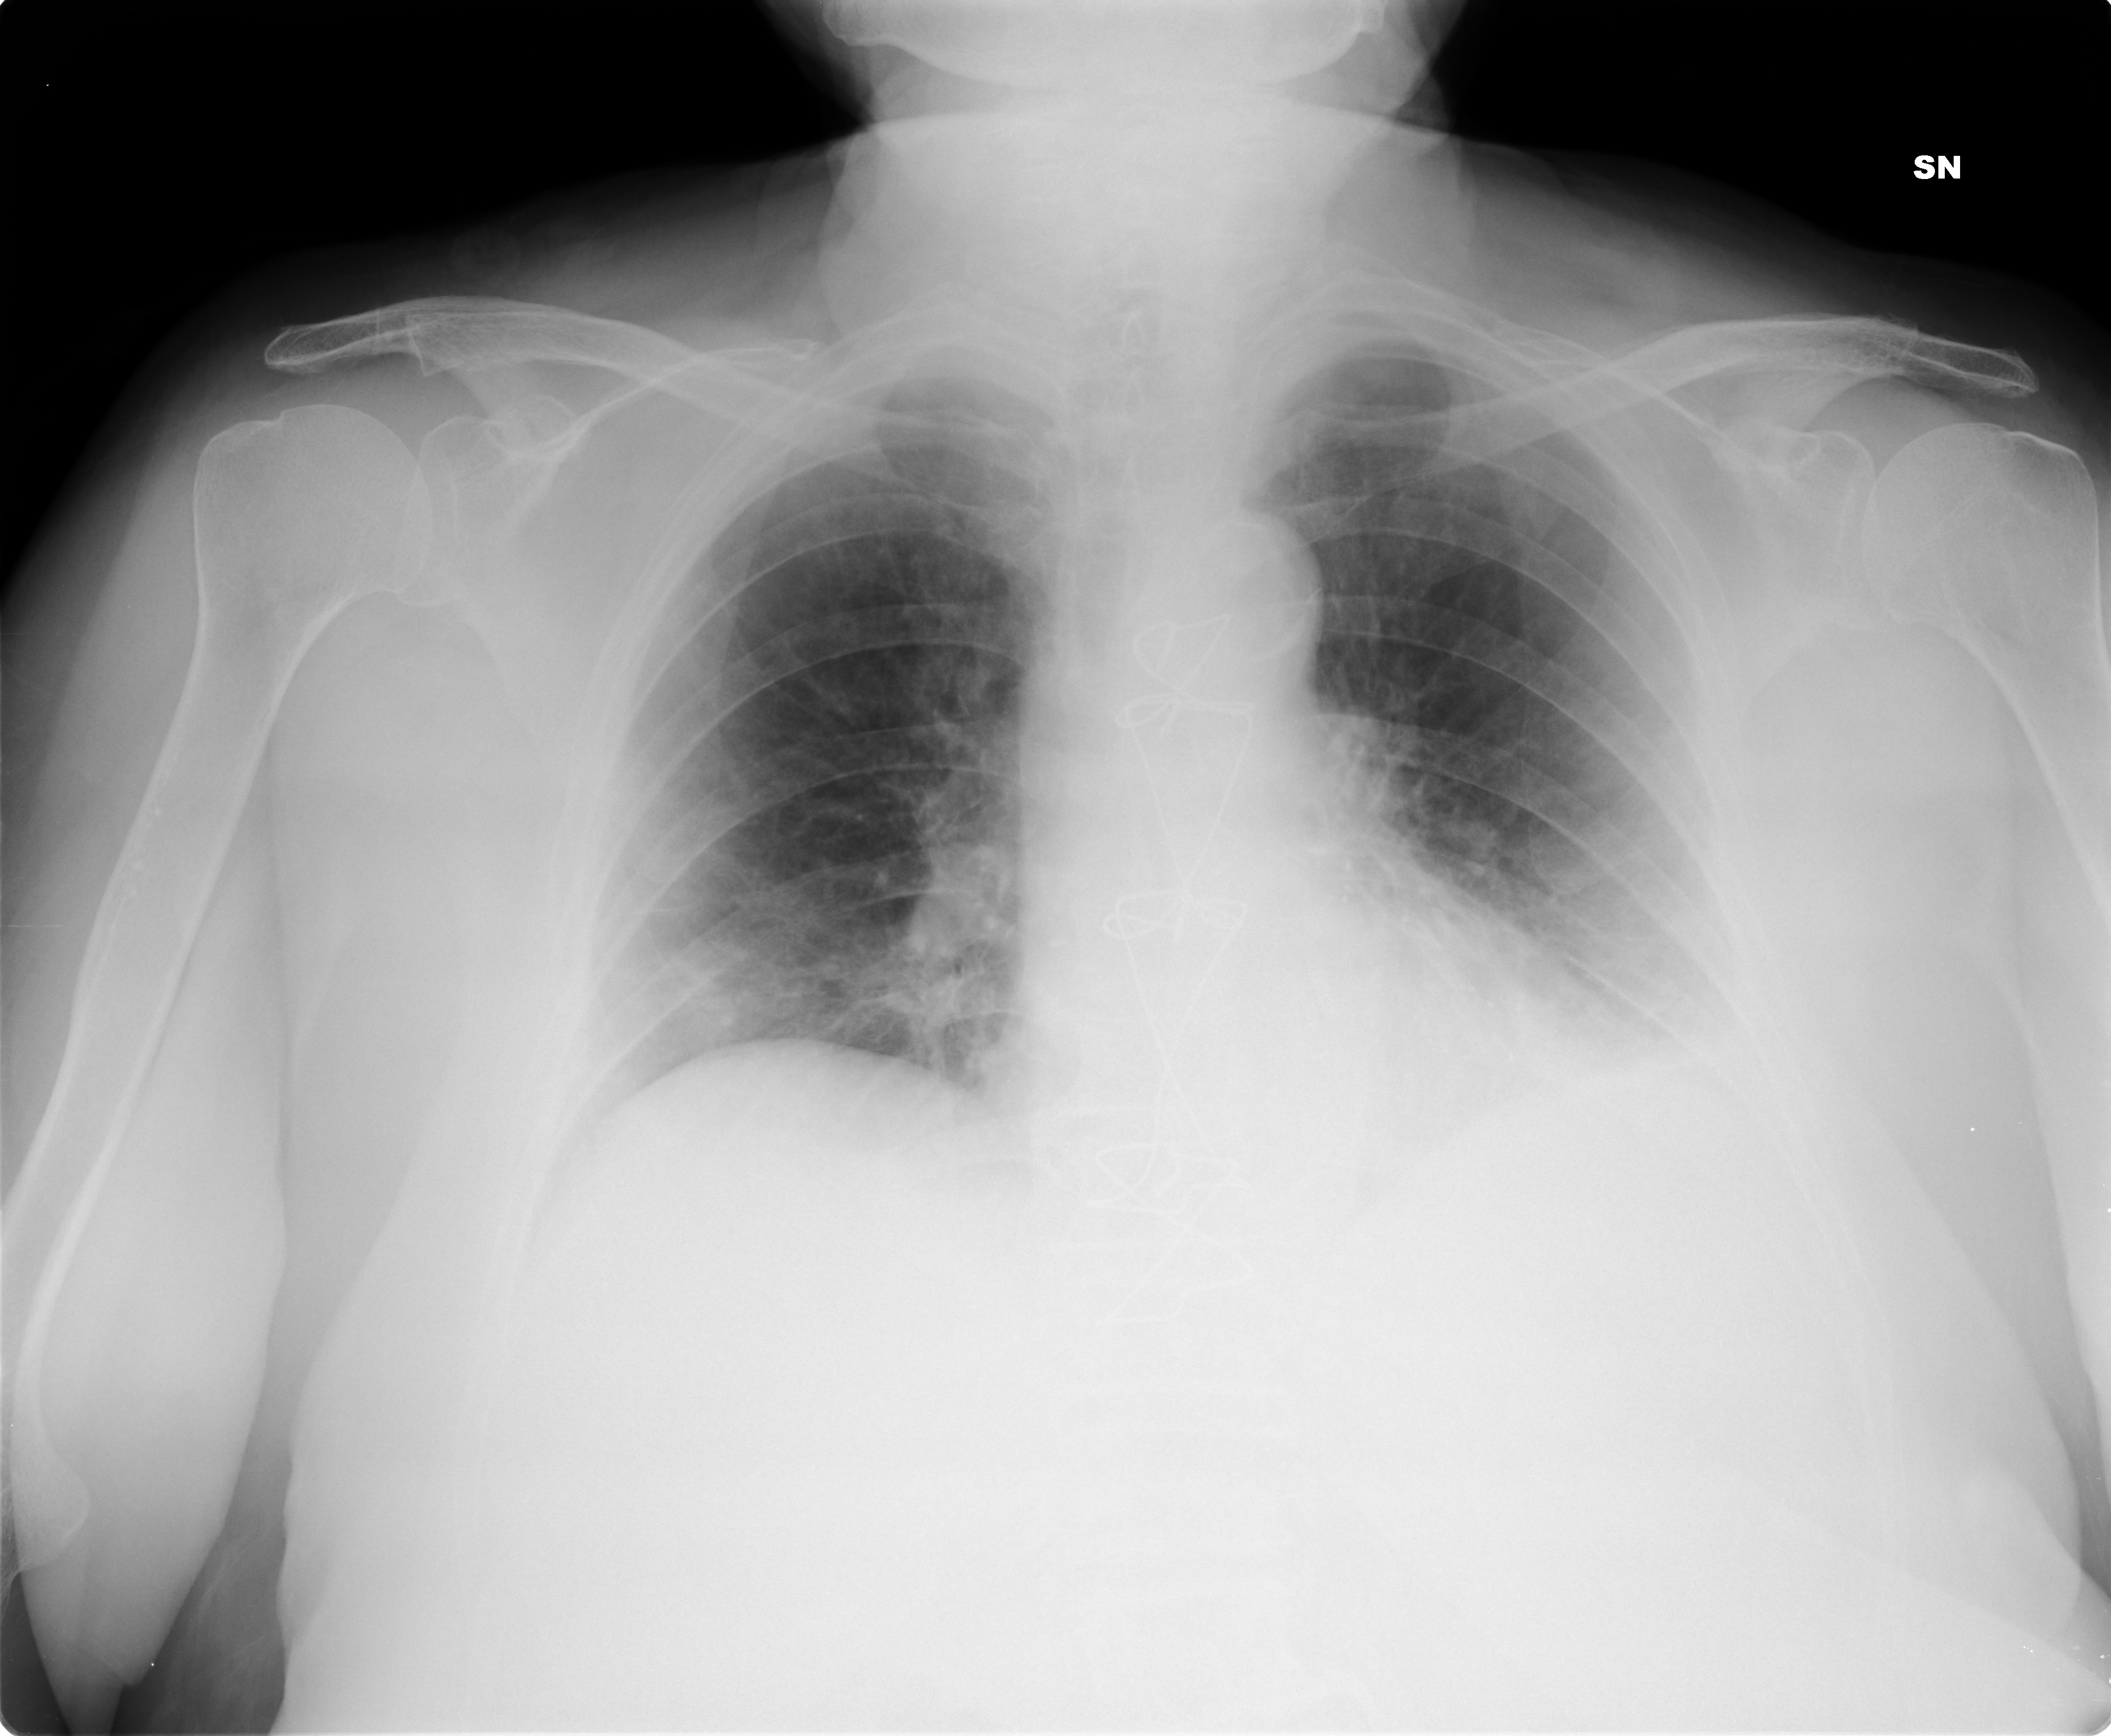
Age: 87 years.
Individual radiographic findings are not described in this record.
Study: chest X-ray
Patient sex: female
Radiologists' label: abnormal (finding recorded)
SARS-CoV-2 swab result: positive (virus detected)